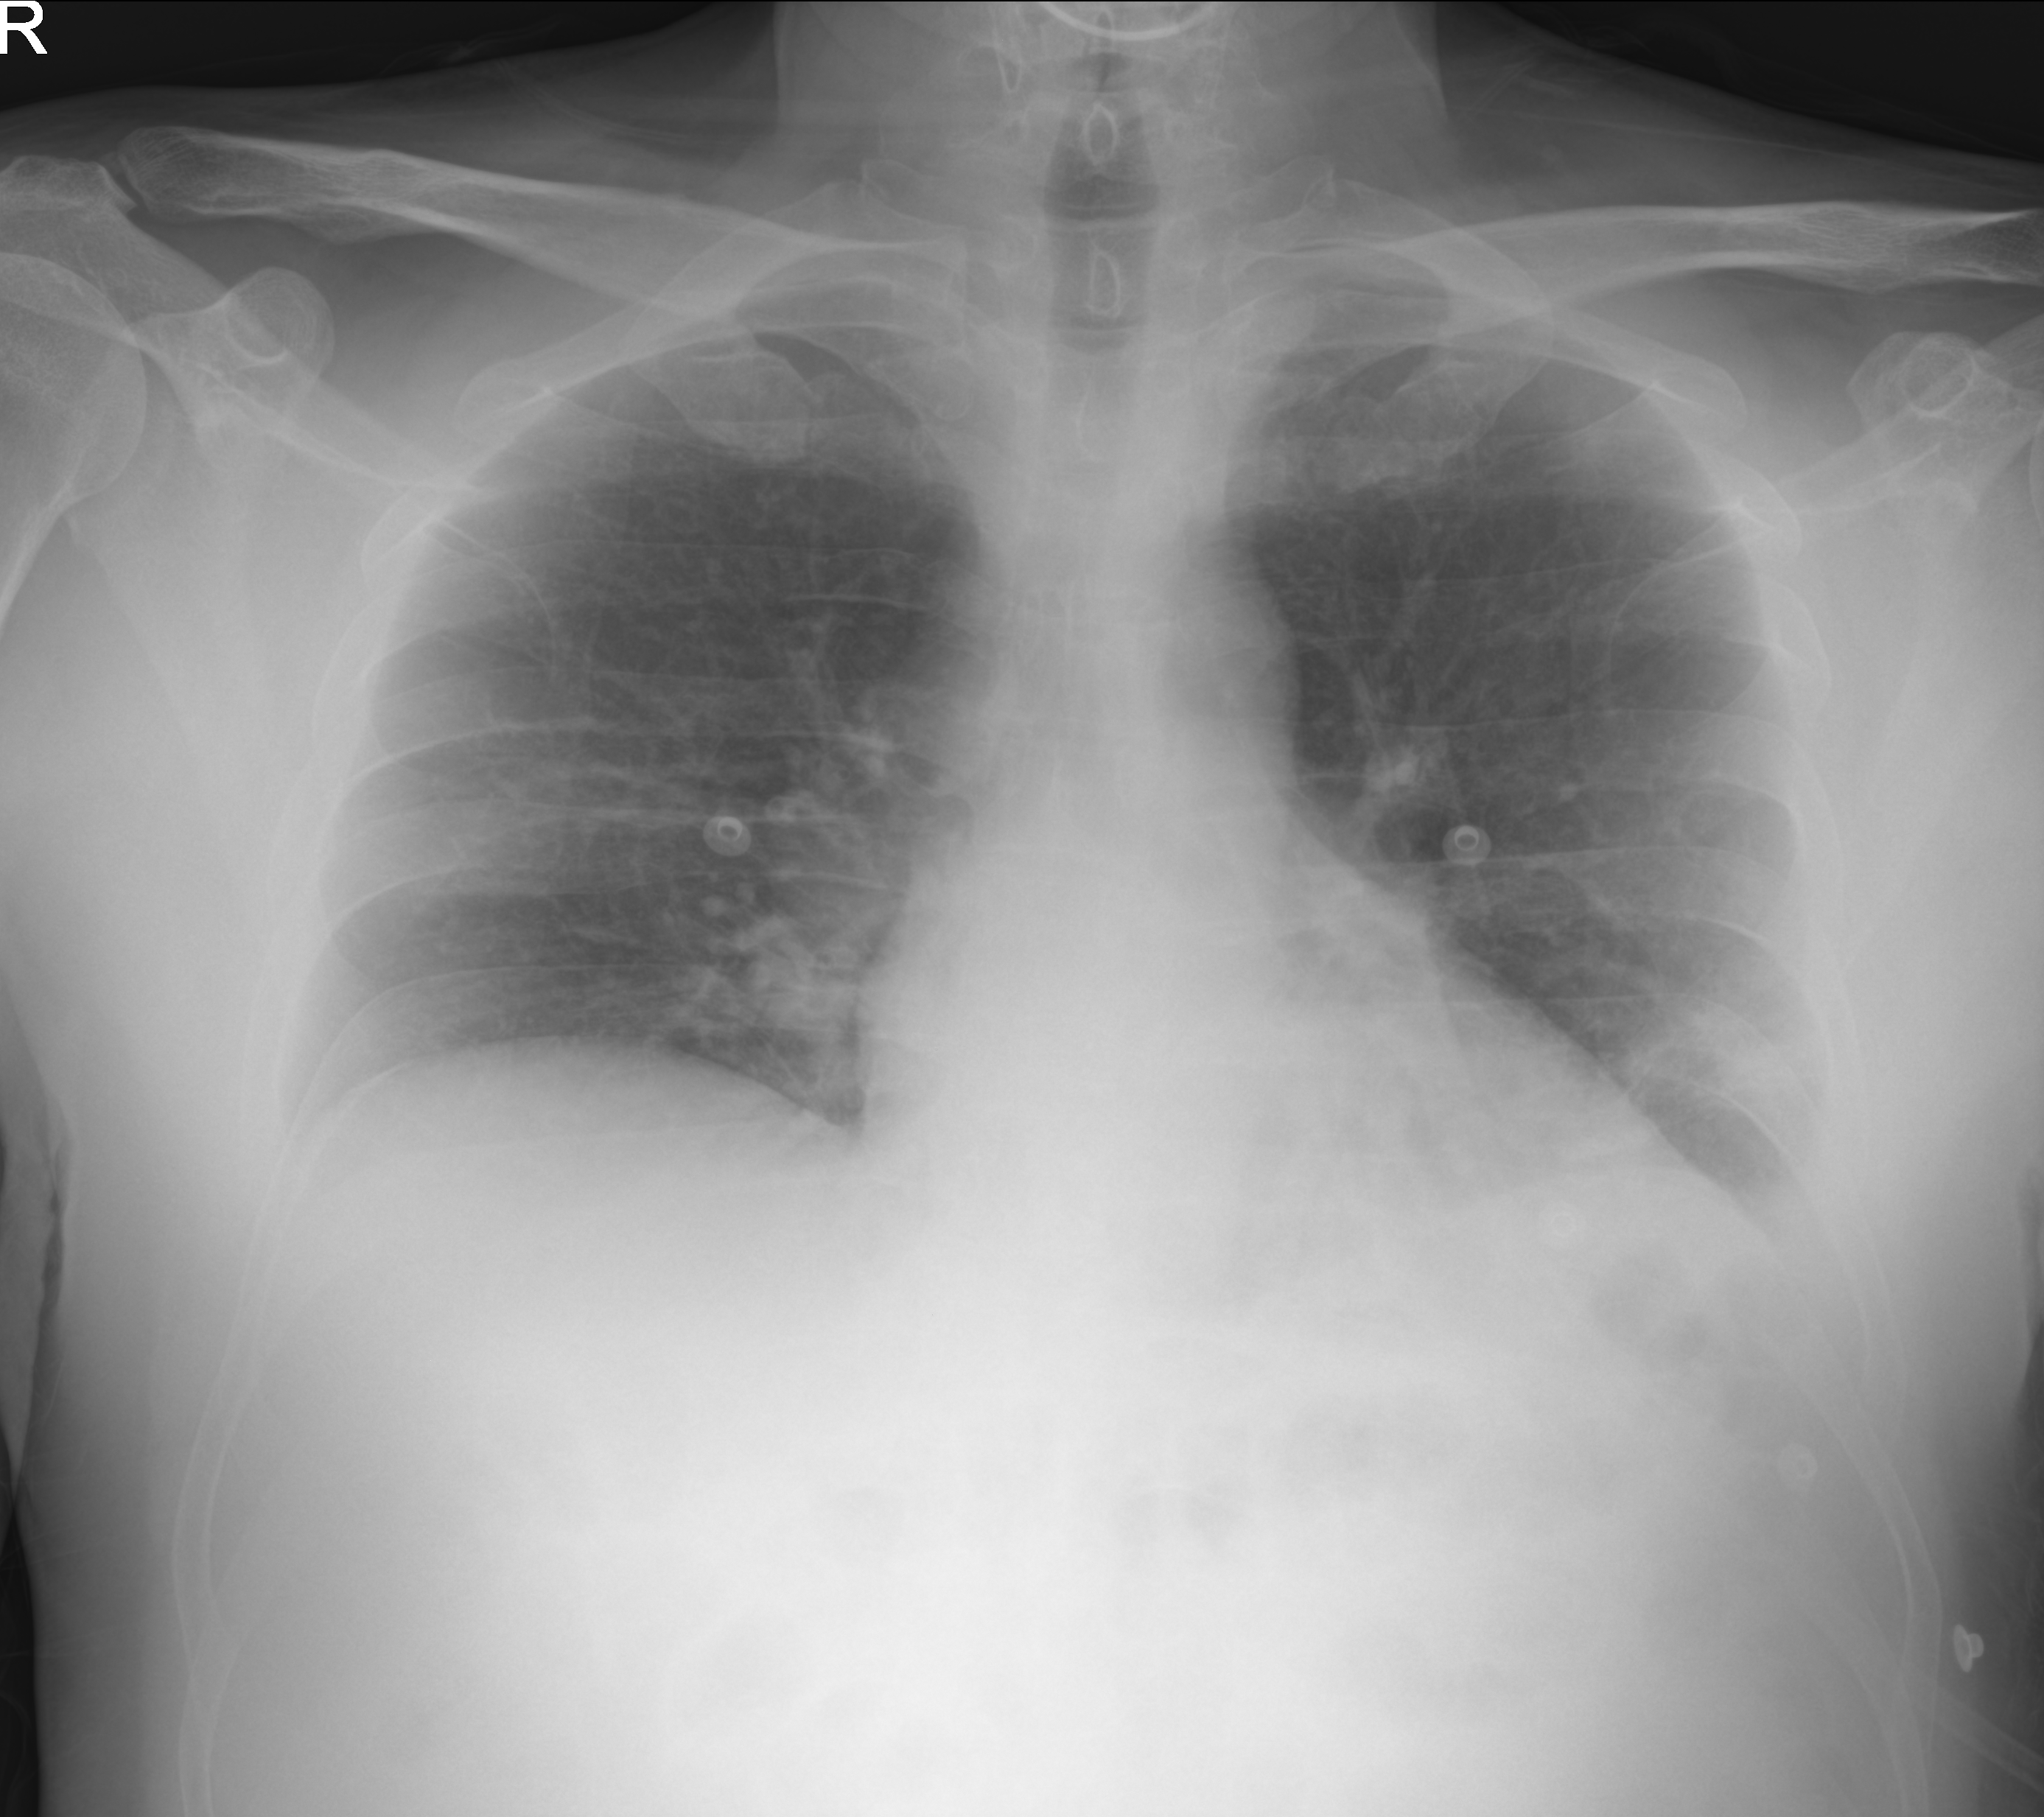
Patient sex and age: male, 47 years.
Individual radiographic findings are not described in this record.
Radiograph of the thorax, AP projection.
A nasopharyngeal swab confirmed SARS-CoV-2 infection in this patient.